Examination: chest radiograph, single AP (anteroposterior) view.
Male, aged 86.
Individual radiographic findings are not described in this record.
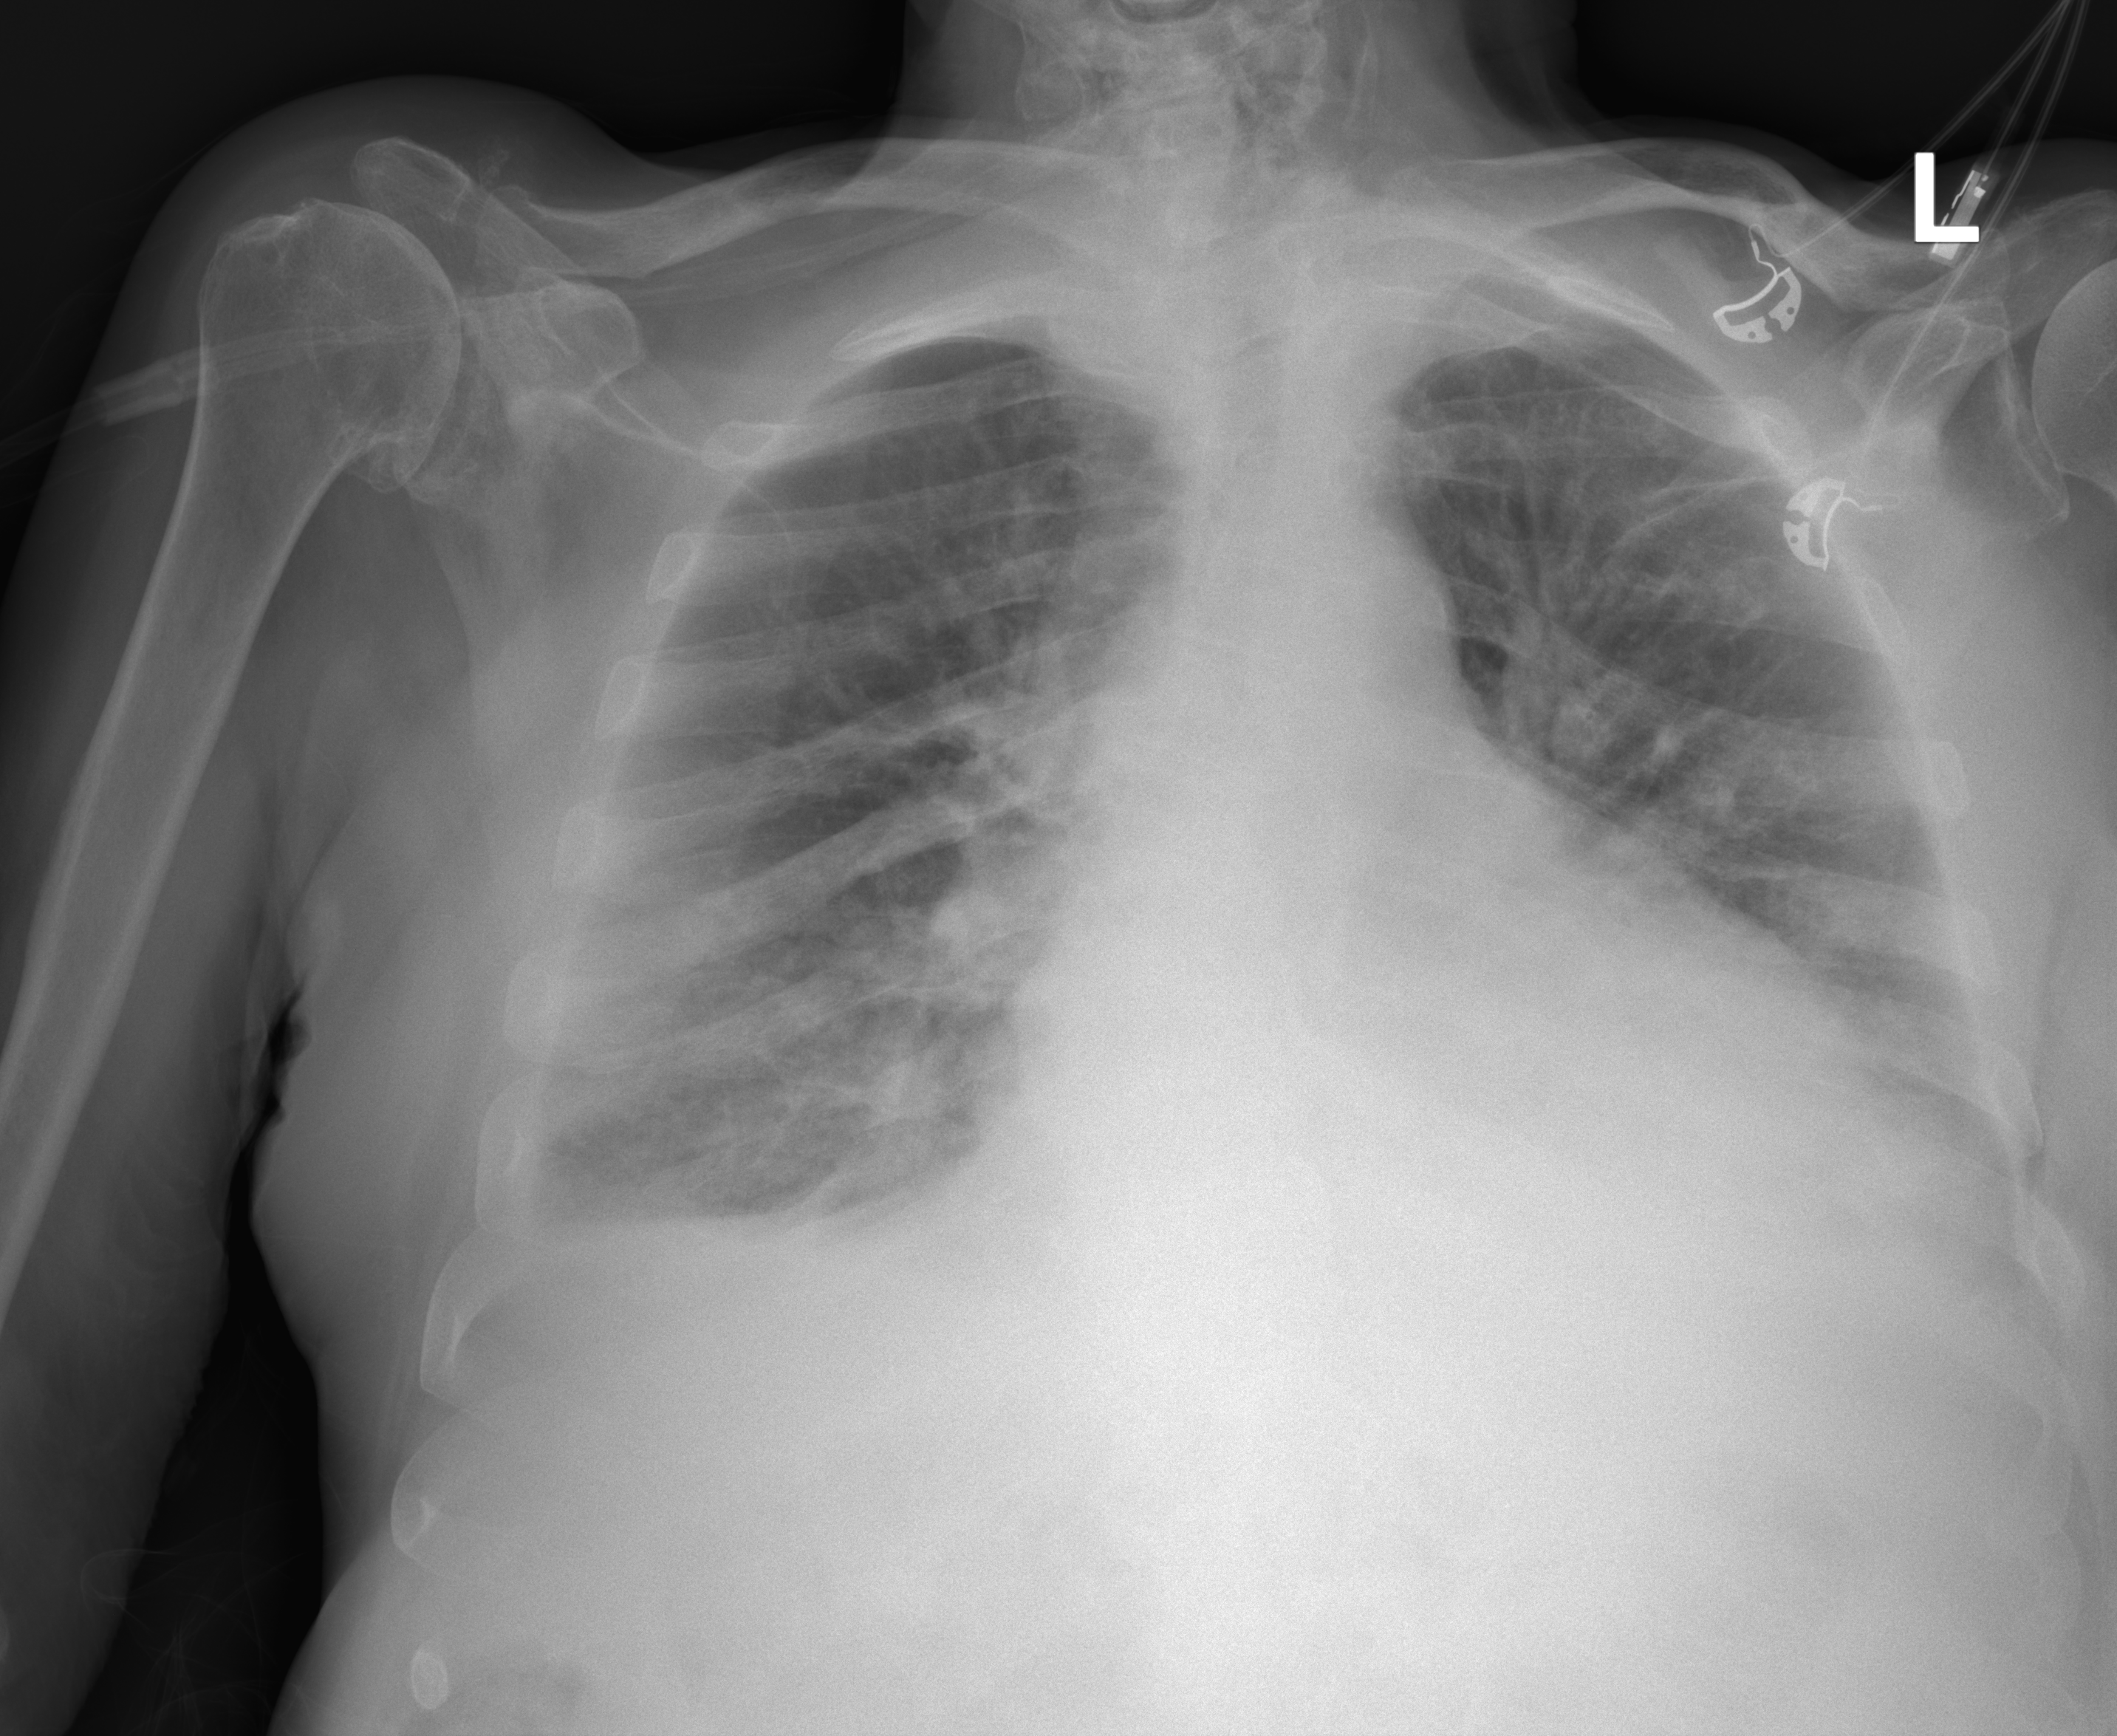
A nasopharyngeal swab confirmed SARS-CoV-2 infection in this patient.